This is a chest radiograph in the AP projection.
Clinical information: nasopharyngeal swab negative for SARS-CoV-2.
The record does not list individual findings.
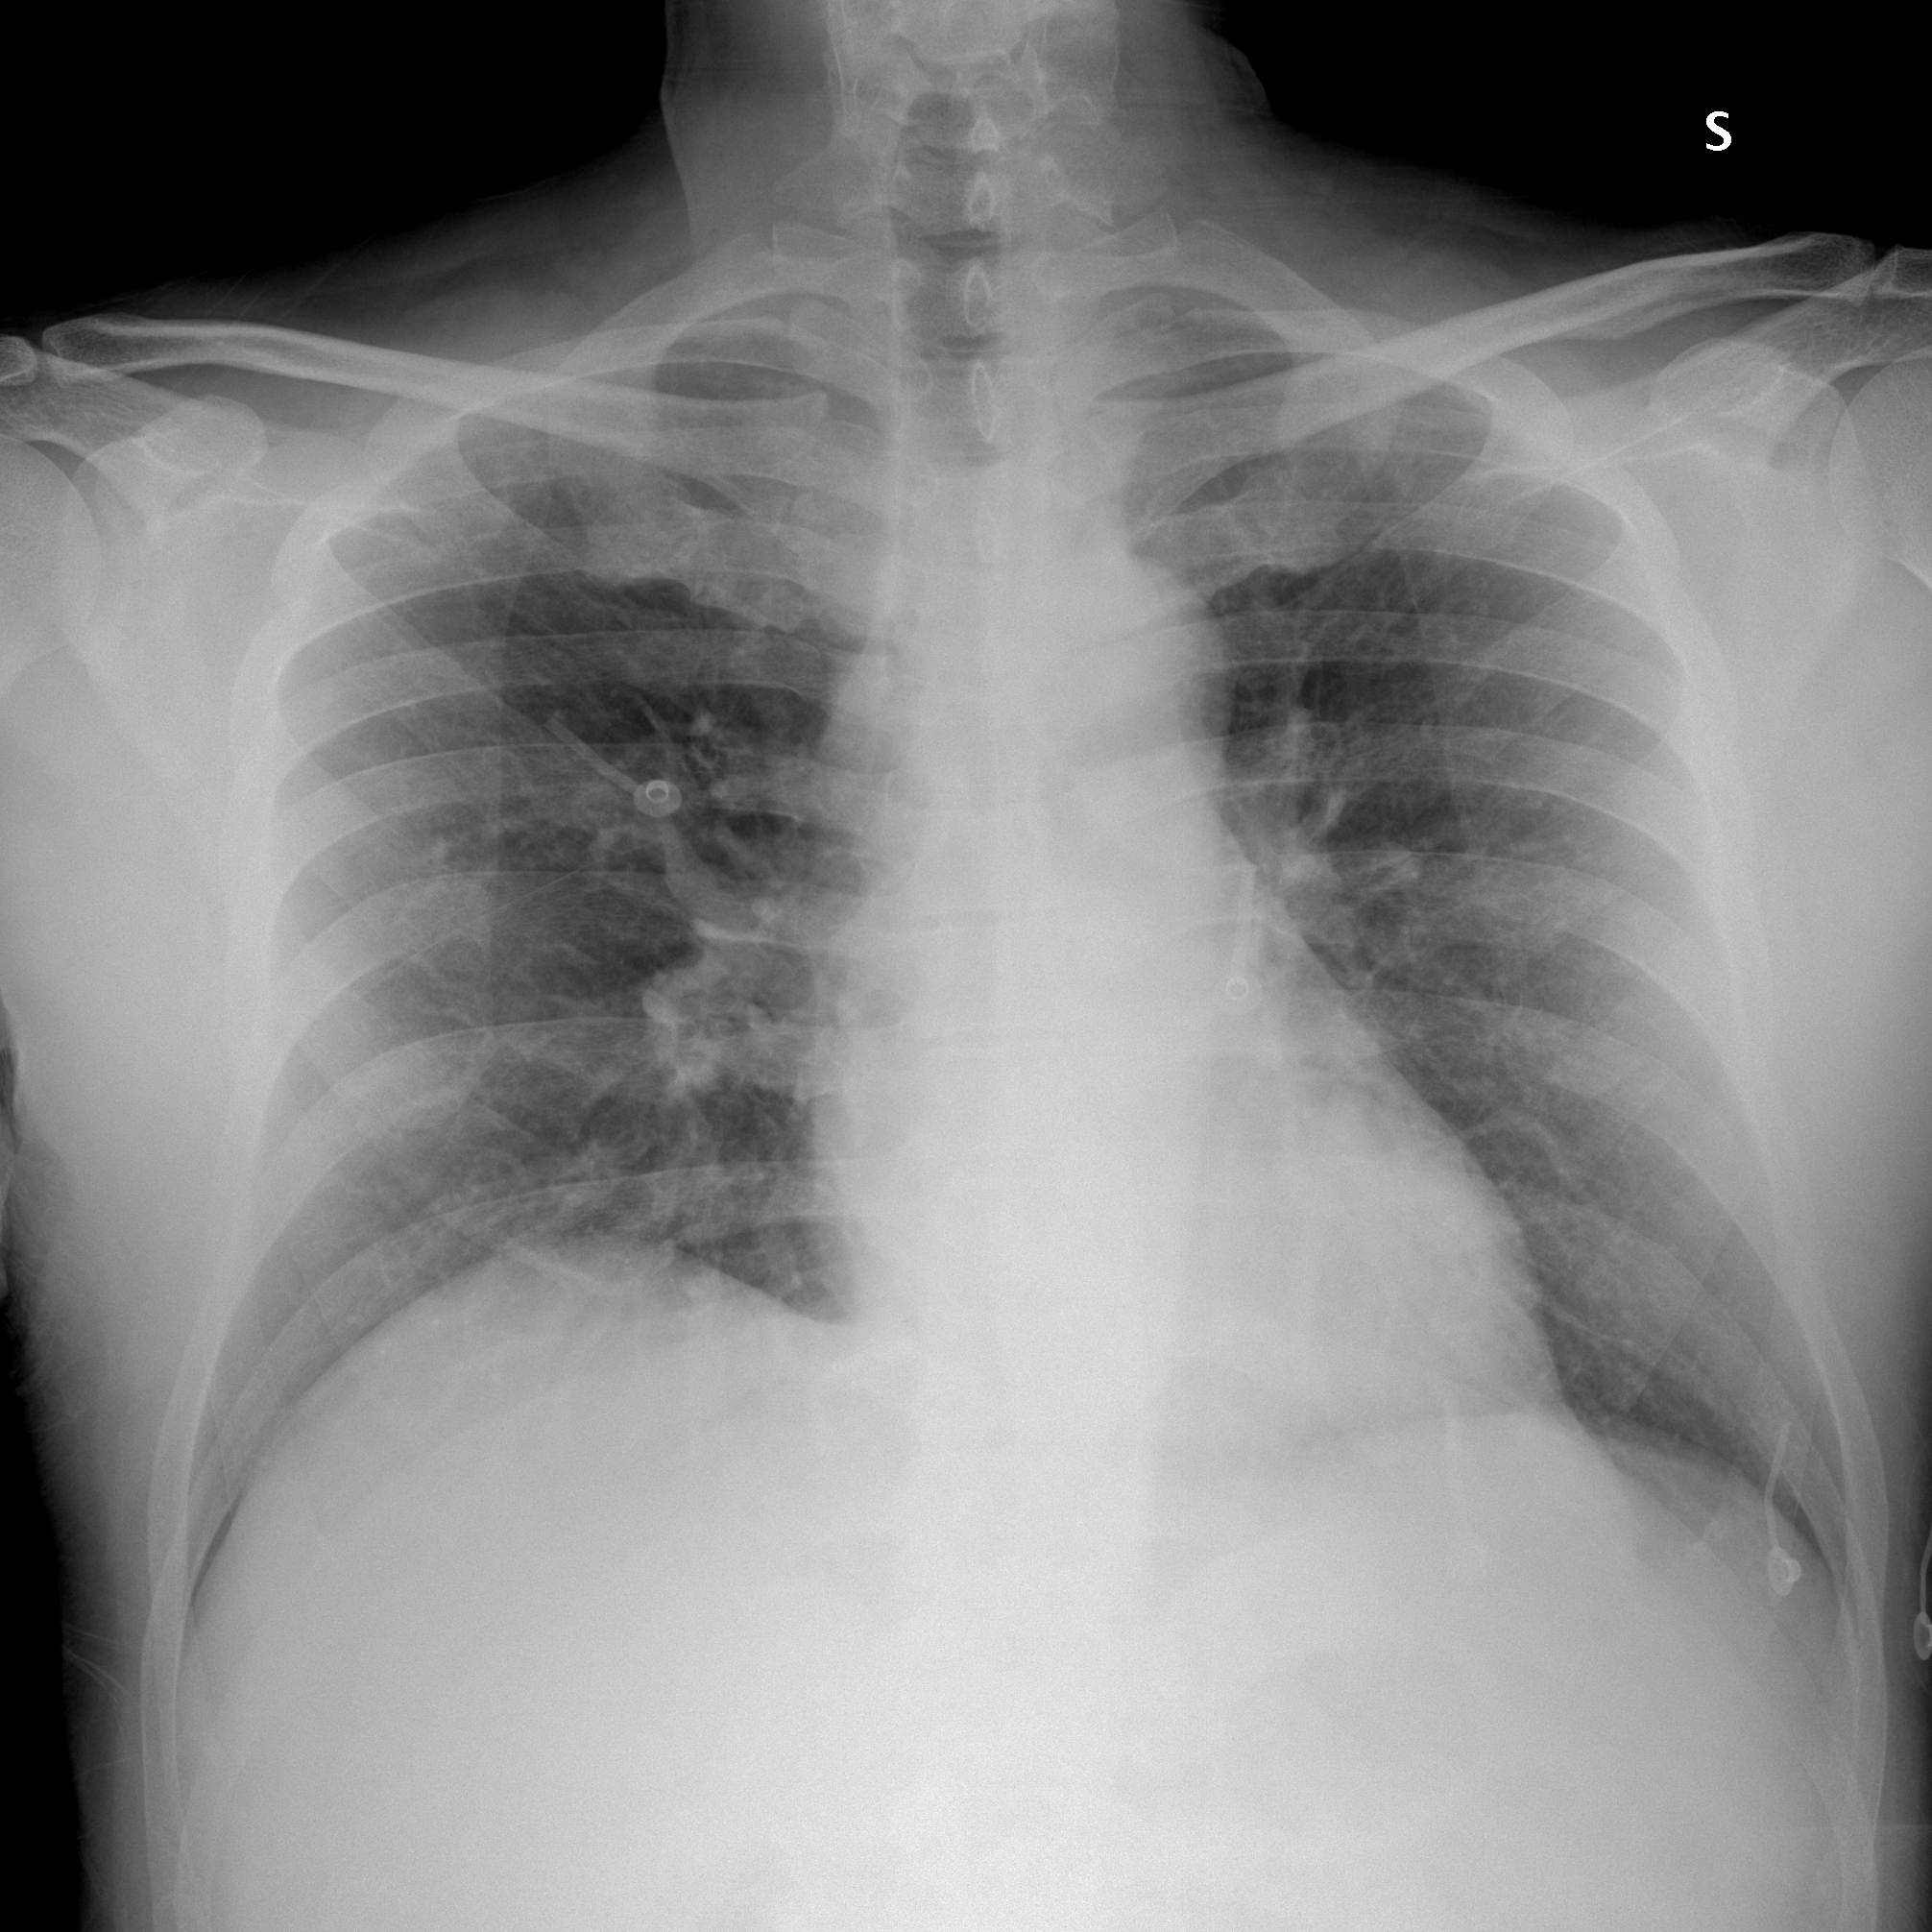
No apparent lung pathology was recorded.